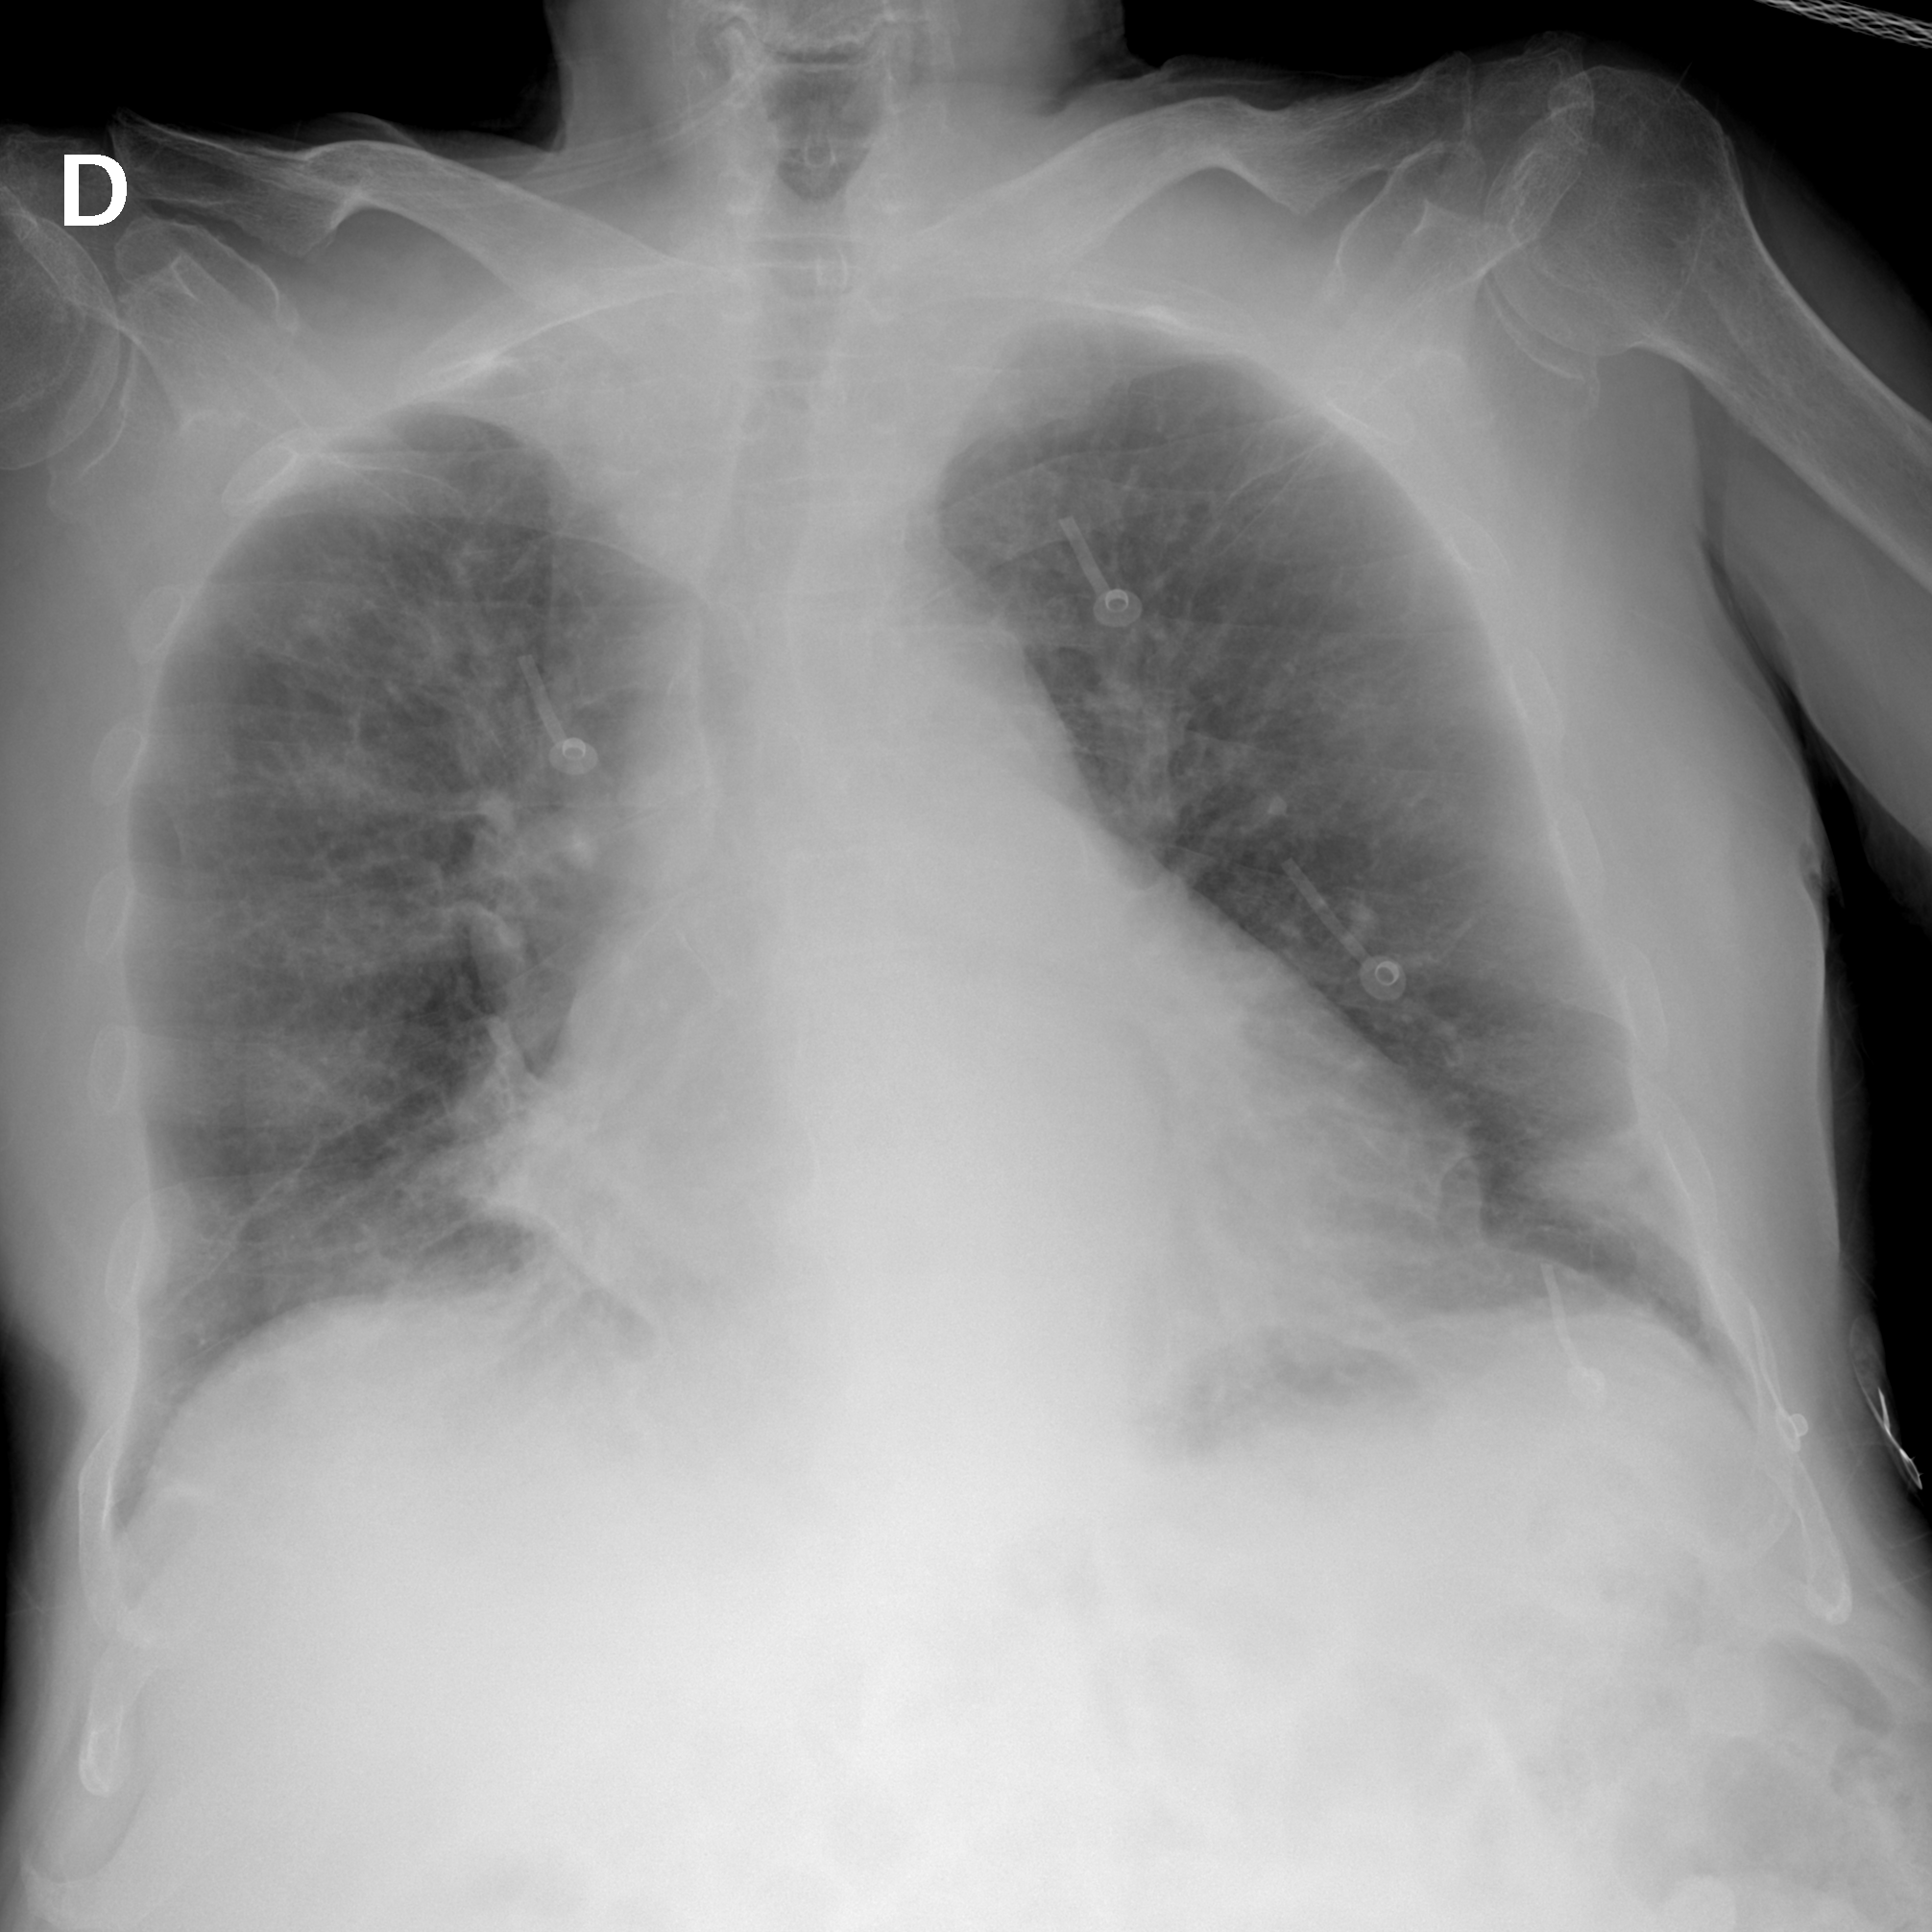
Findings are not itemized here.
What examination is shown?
Chest radiograph, AP view.
Laboratory testing of a nasopharyngeal swab was positive for SARS-CoV-2.